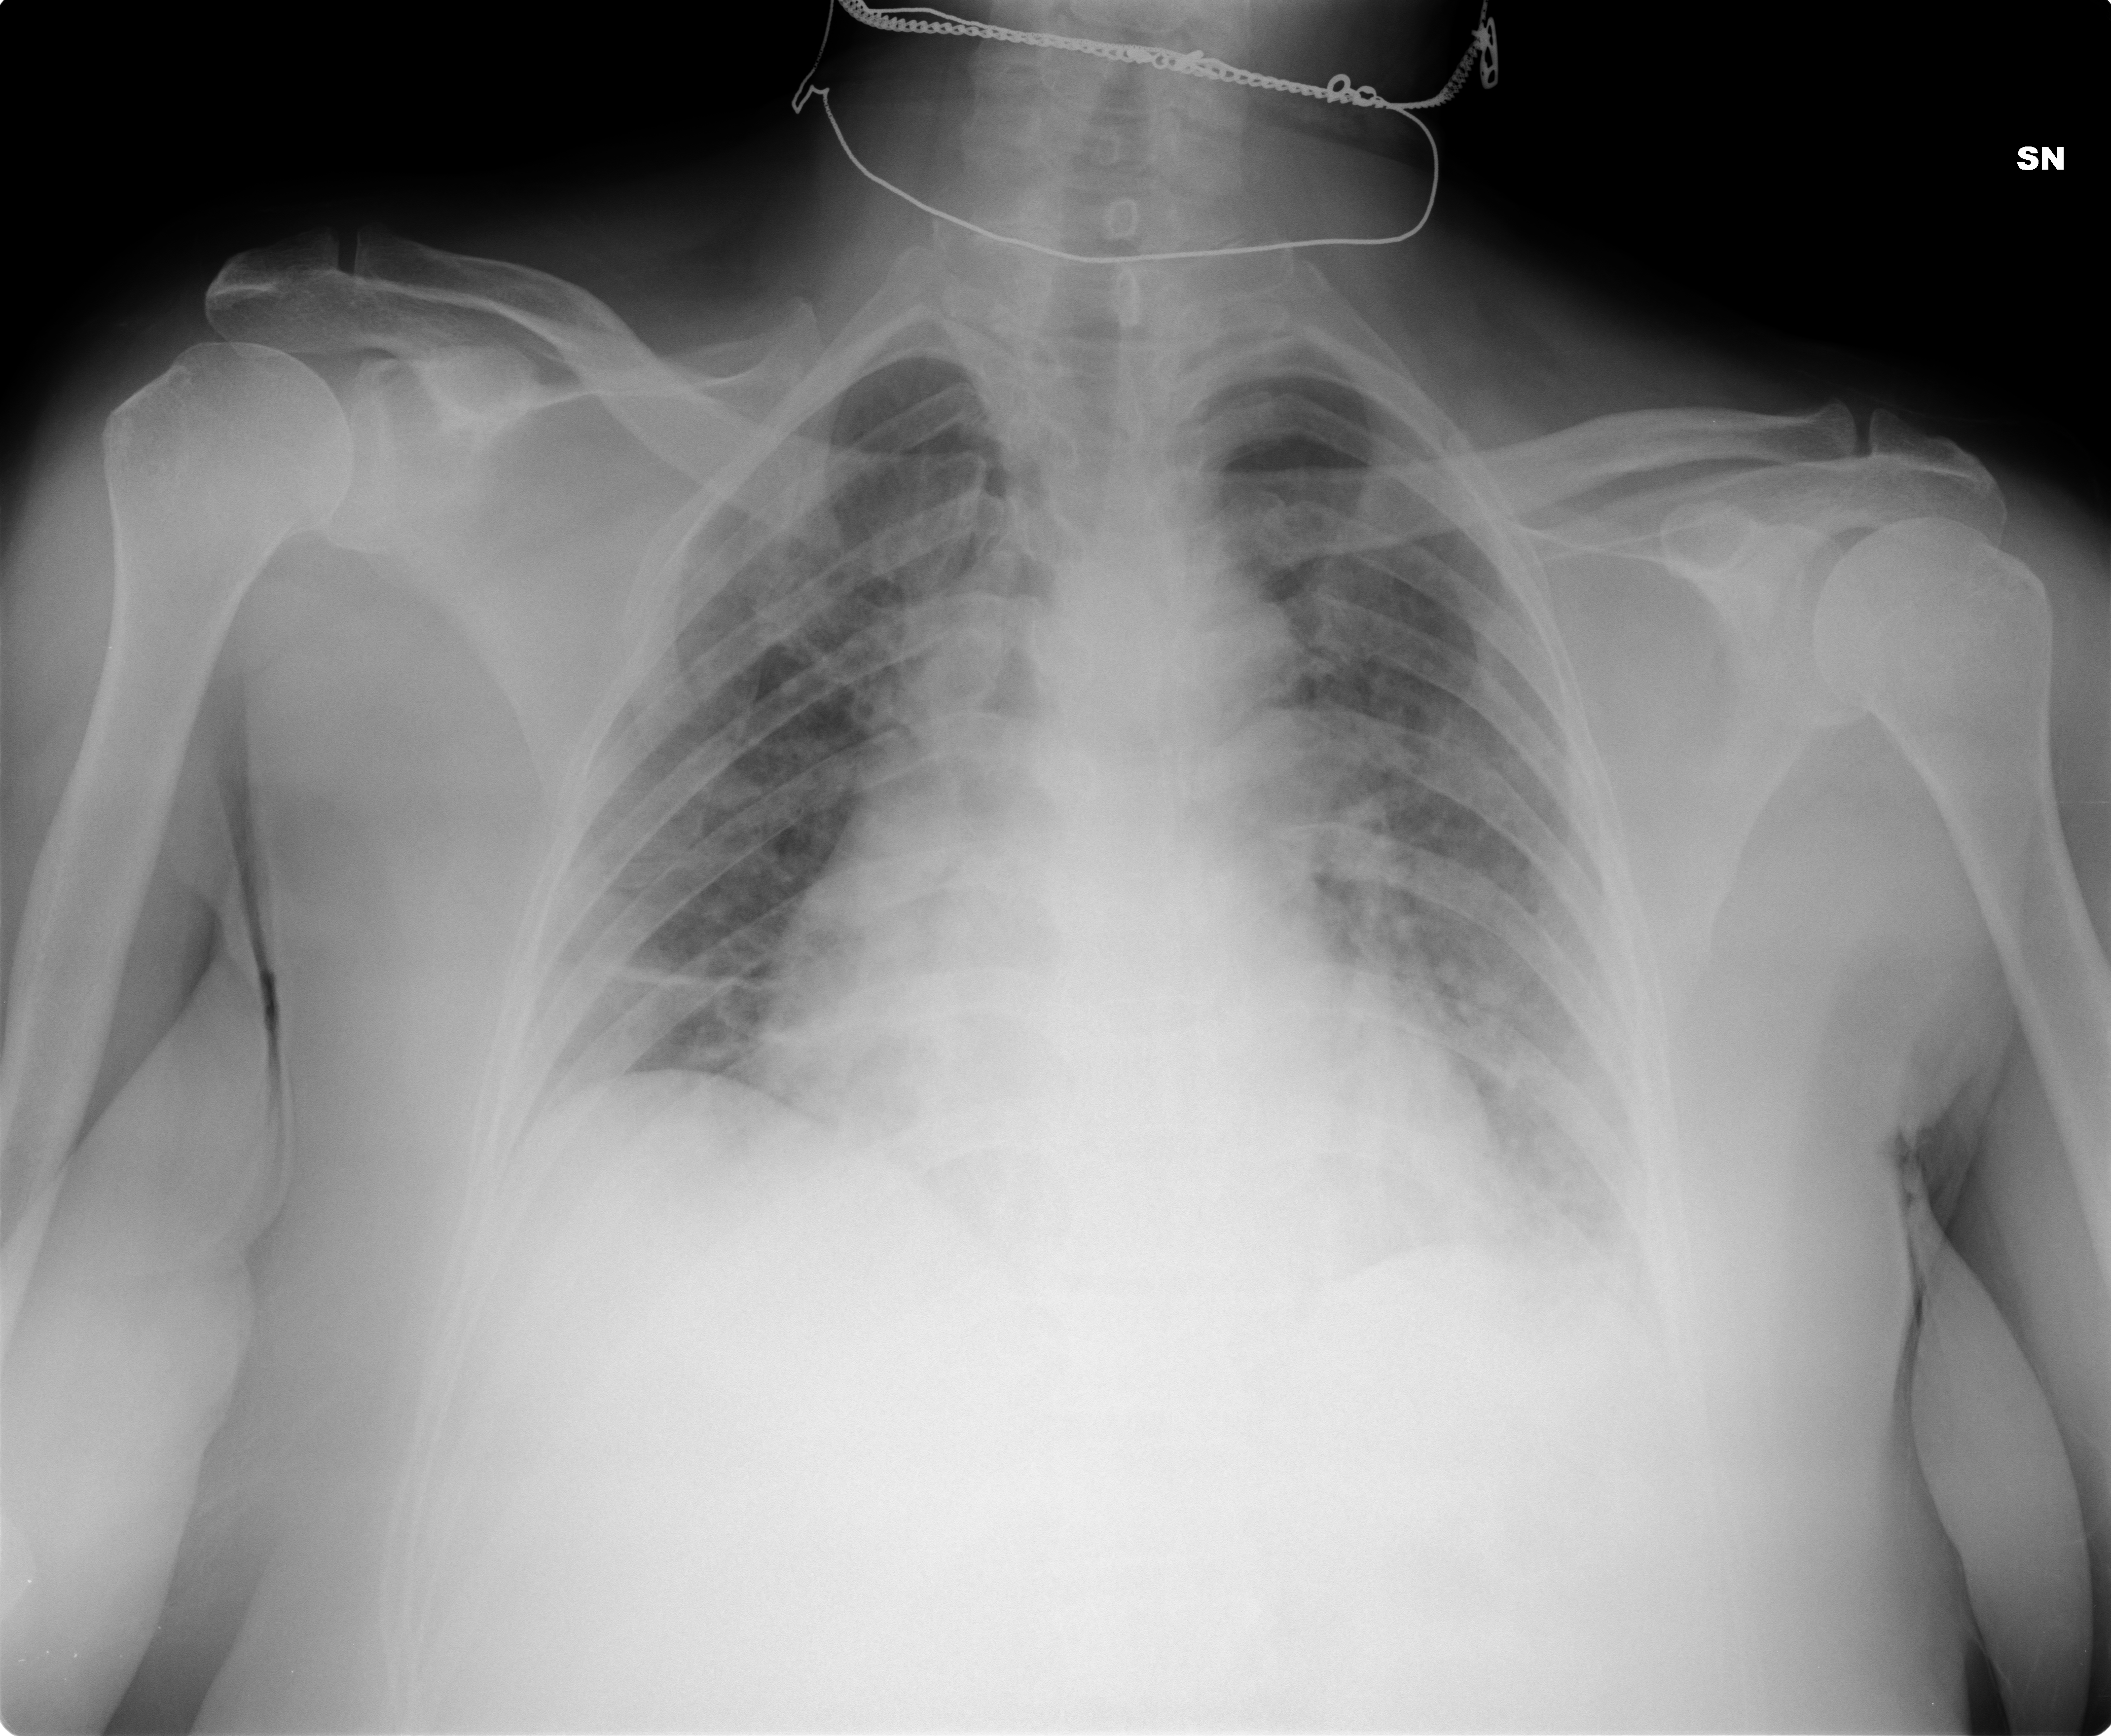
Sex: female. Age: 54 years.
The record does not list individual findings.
Chest radiograph.
LABORATORY (SARS-CoV-2, nasopharyngeal swab):
Positive (virus detected).
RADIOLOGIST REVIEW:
Radiological finding recorded.